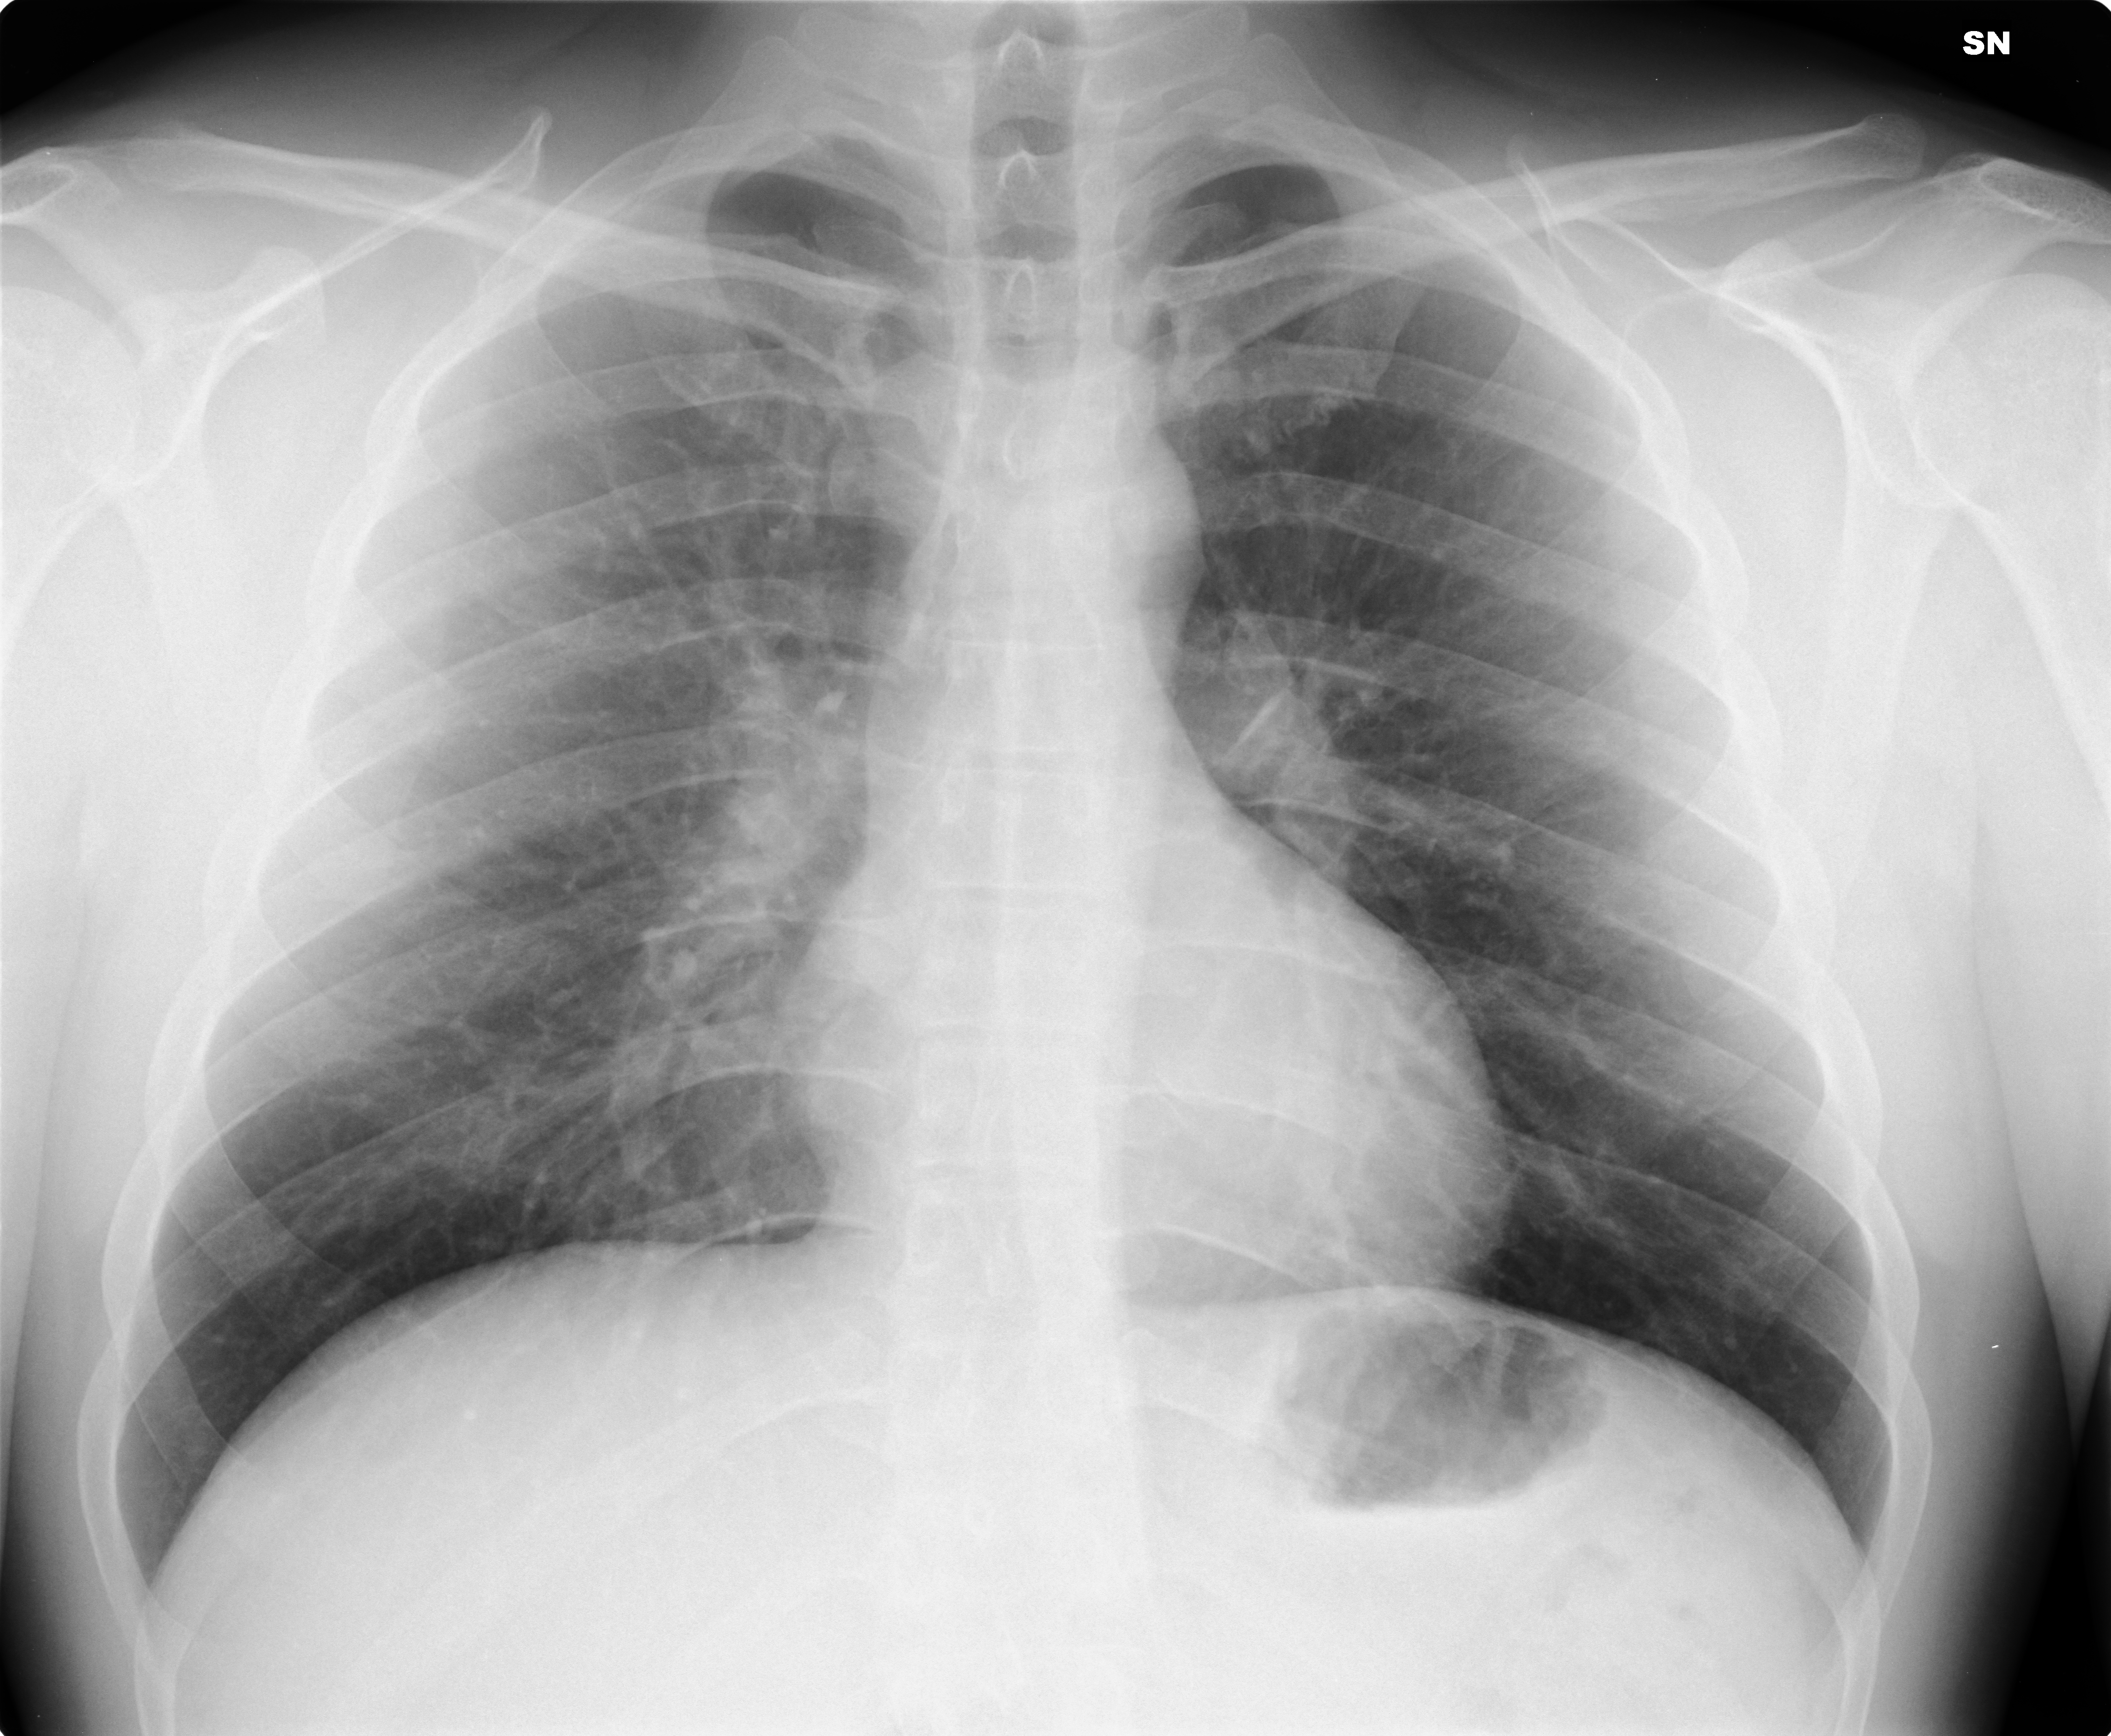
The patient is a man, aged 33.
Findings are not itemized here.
Radiograph of the thorax.
Laboratory testing of a nasopharyngeal swab was negative for SARS-CoV-2.
On radiologist review, no apparent lung pathology was seen.